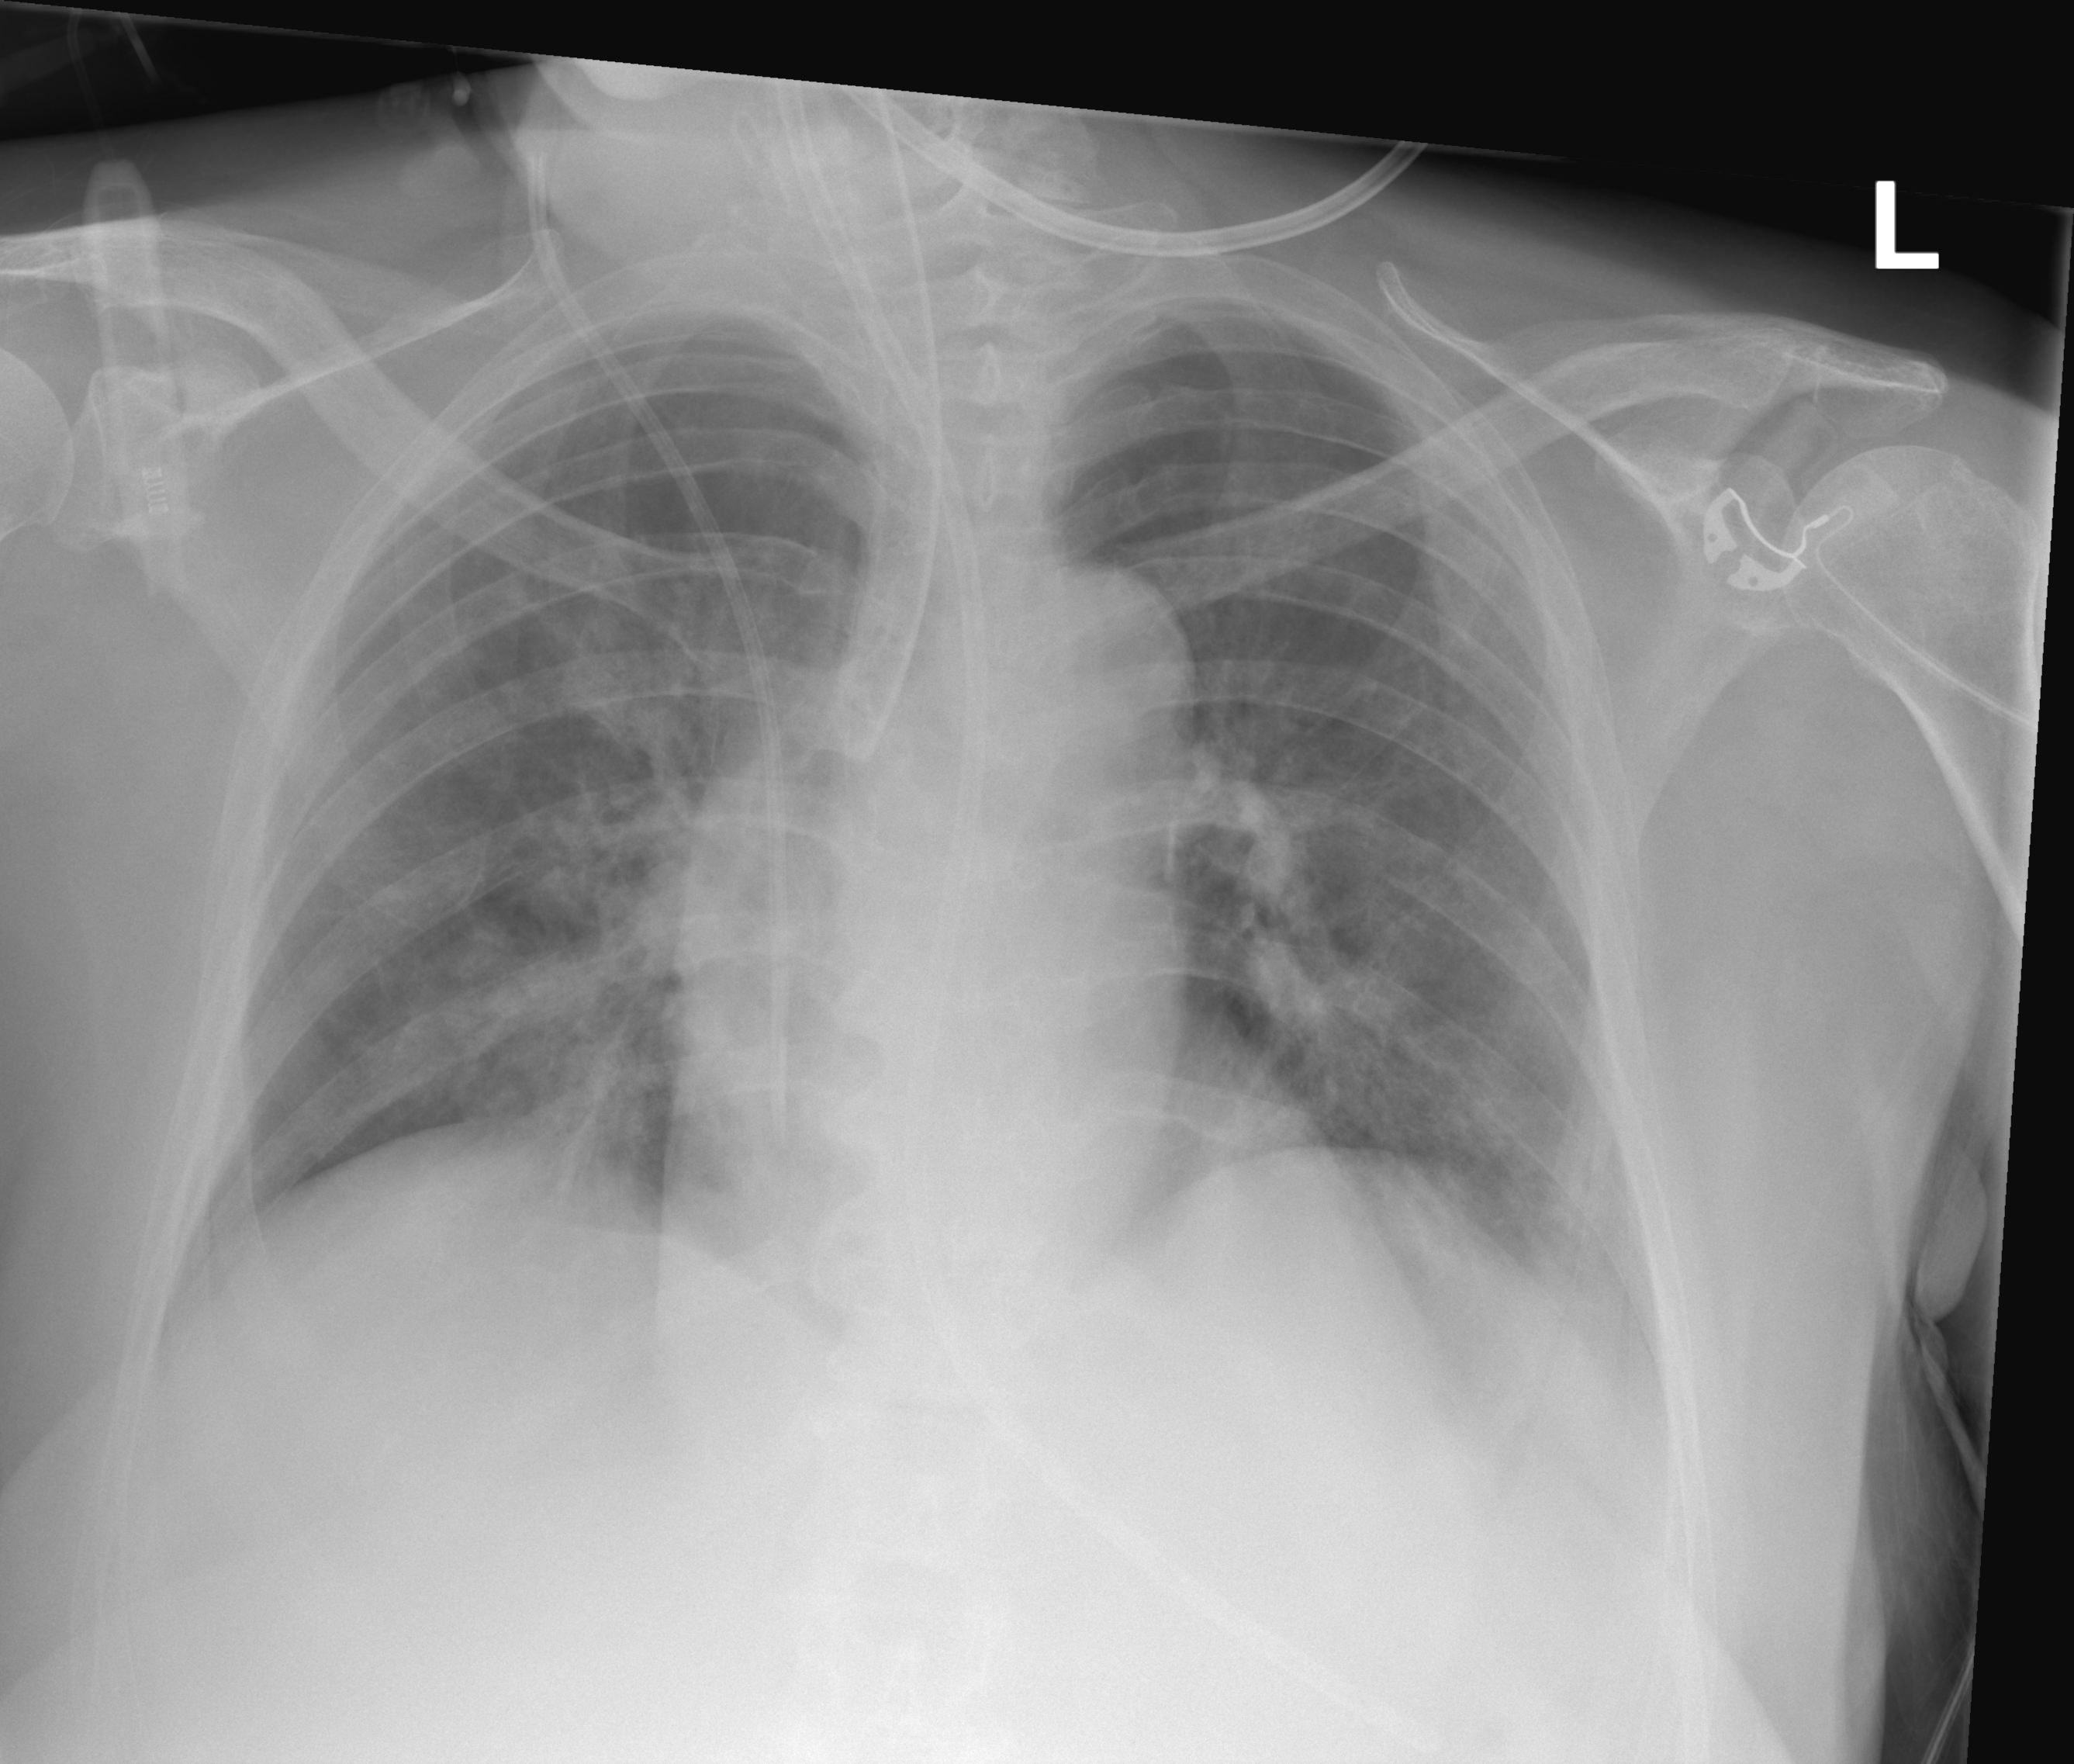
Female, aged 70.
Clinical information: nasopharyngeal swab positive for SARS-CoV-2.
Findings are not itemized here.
Examination: chest radiograph, single AP view.
The examination was labelled abnormal.